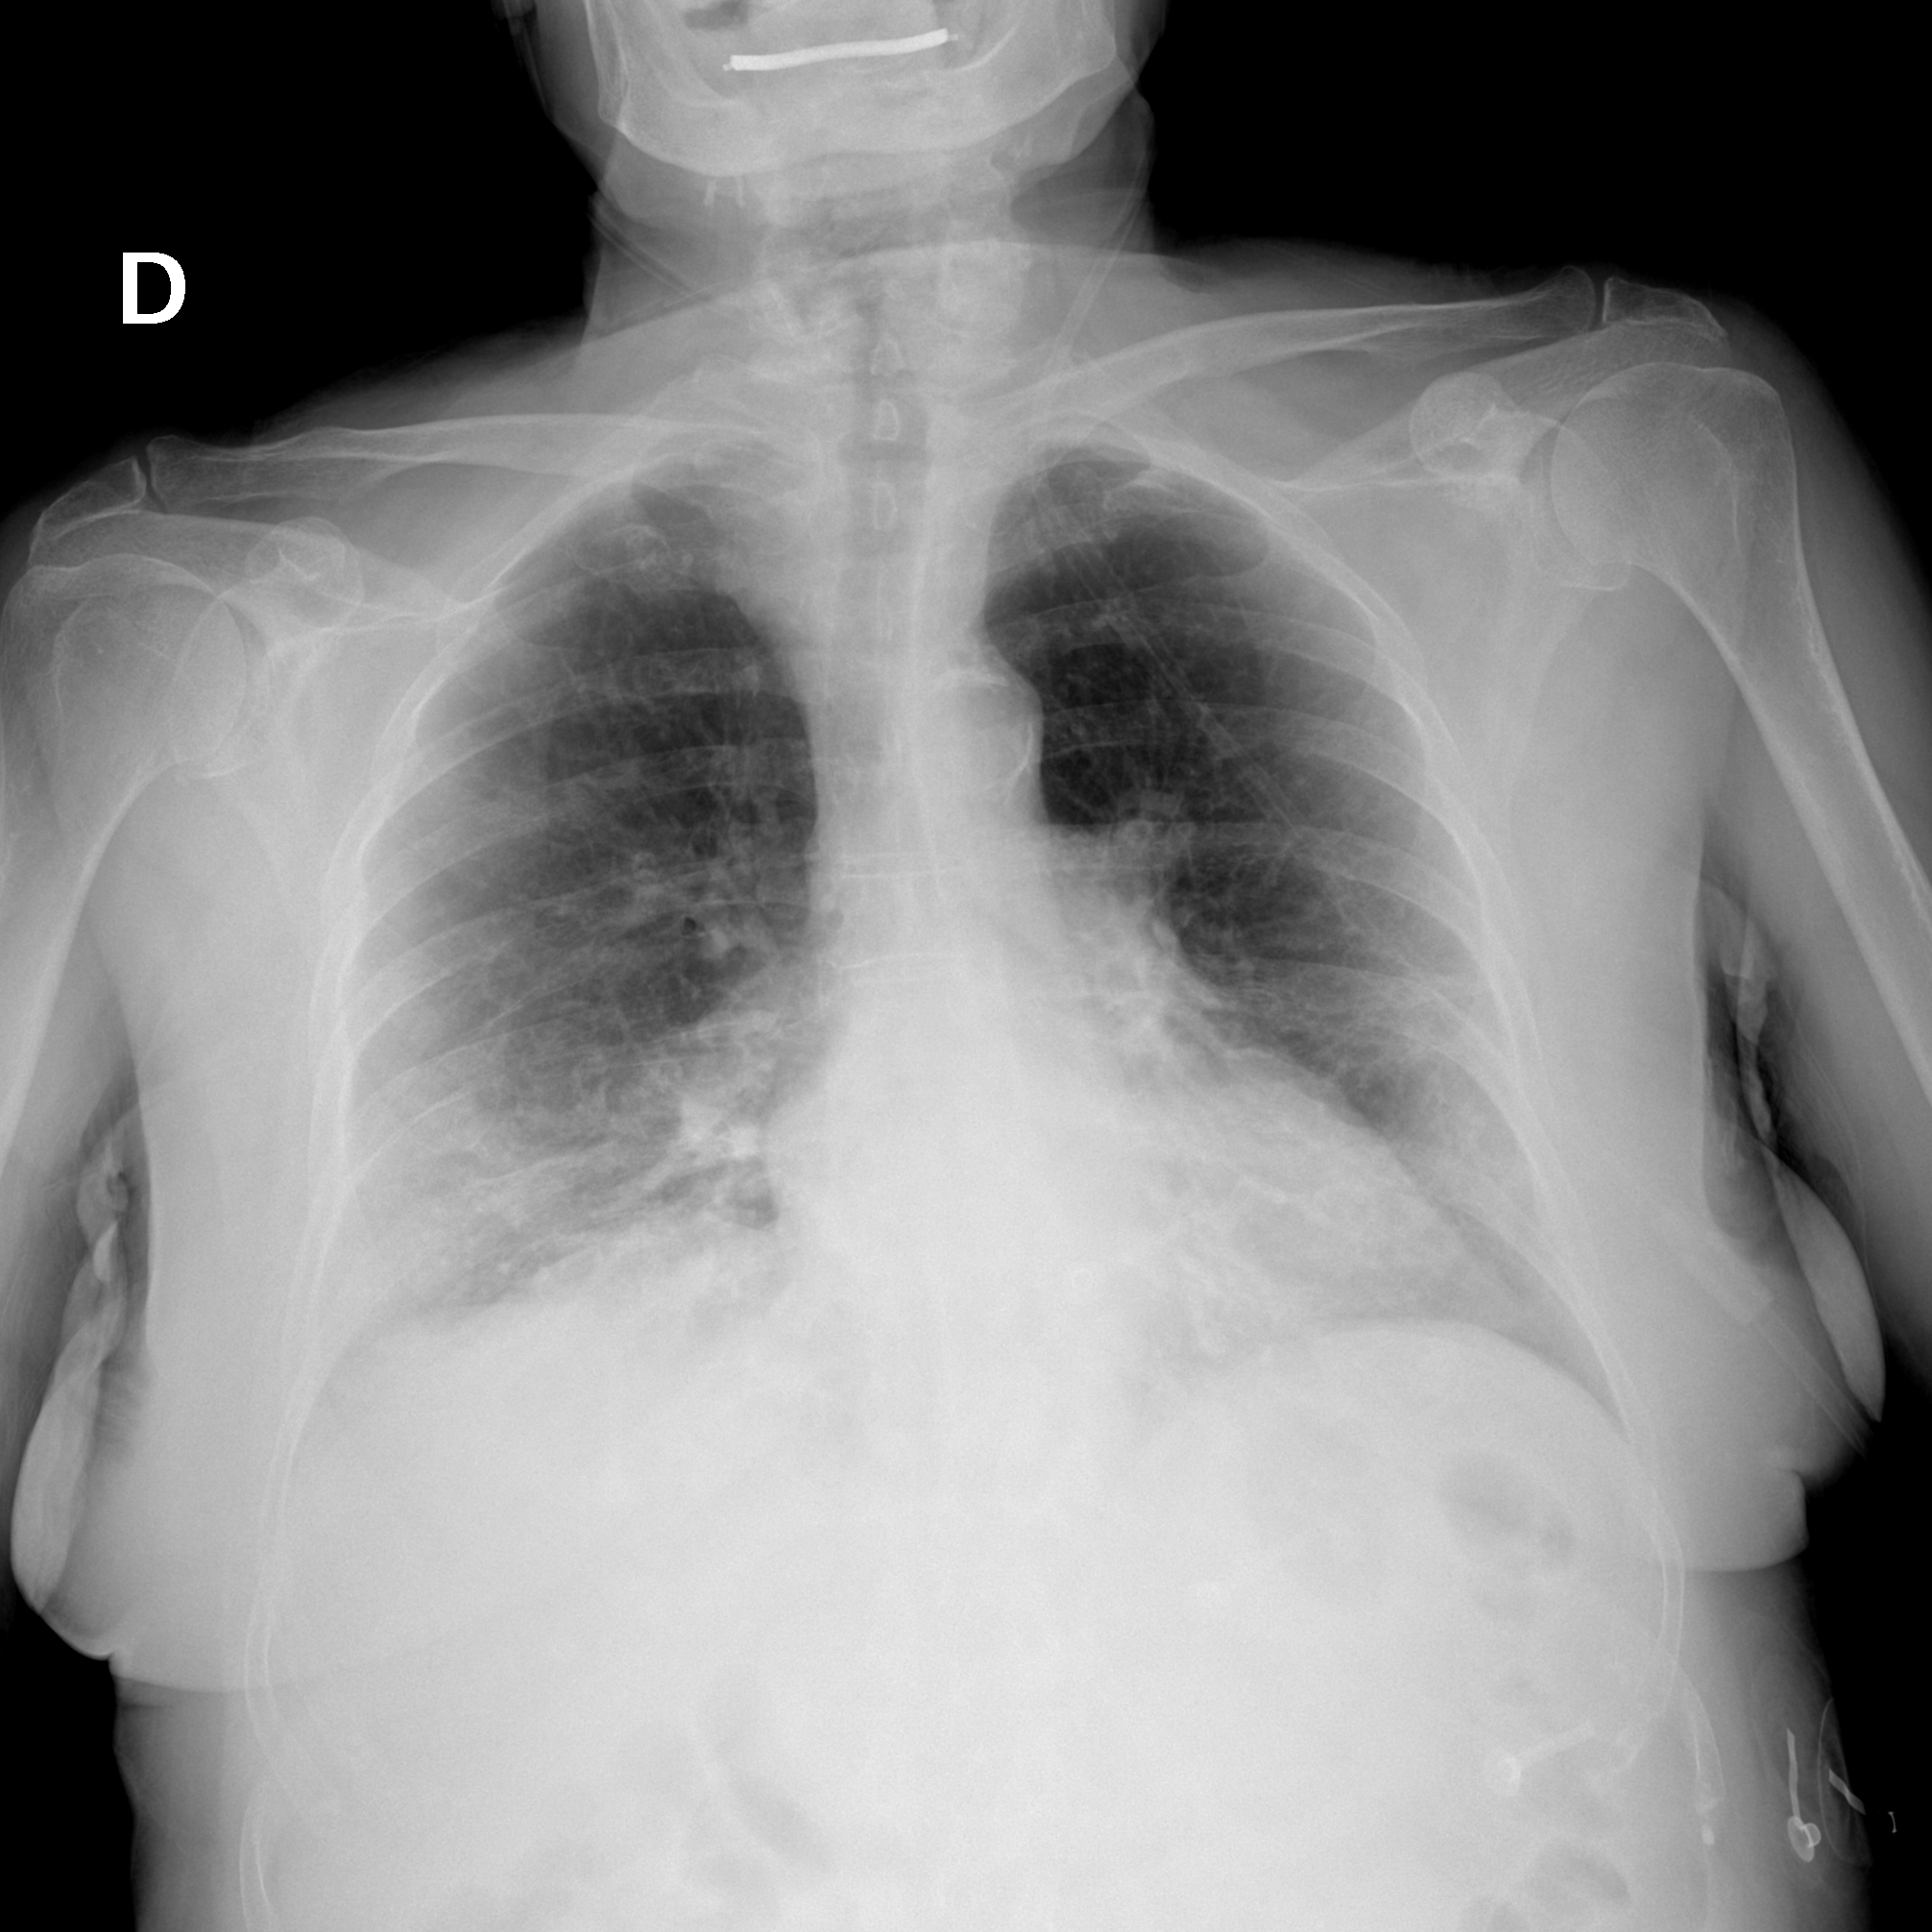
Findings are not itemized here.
CXR, AP.
Laboratory testing of a nasopharyngeal swab was positive for SARS-CoV-2.